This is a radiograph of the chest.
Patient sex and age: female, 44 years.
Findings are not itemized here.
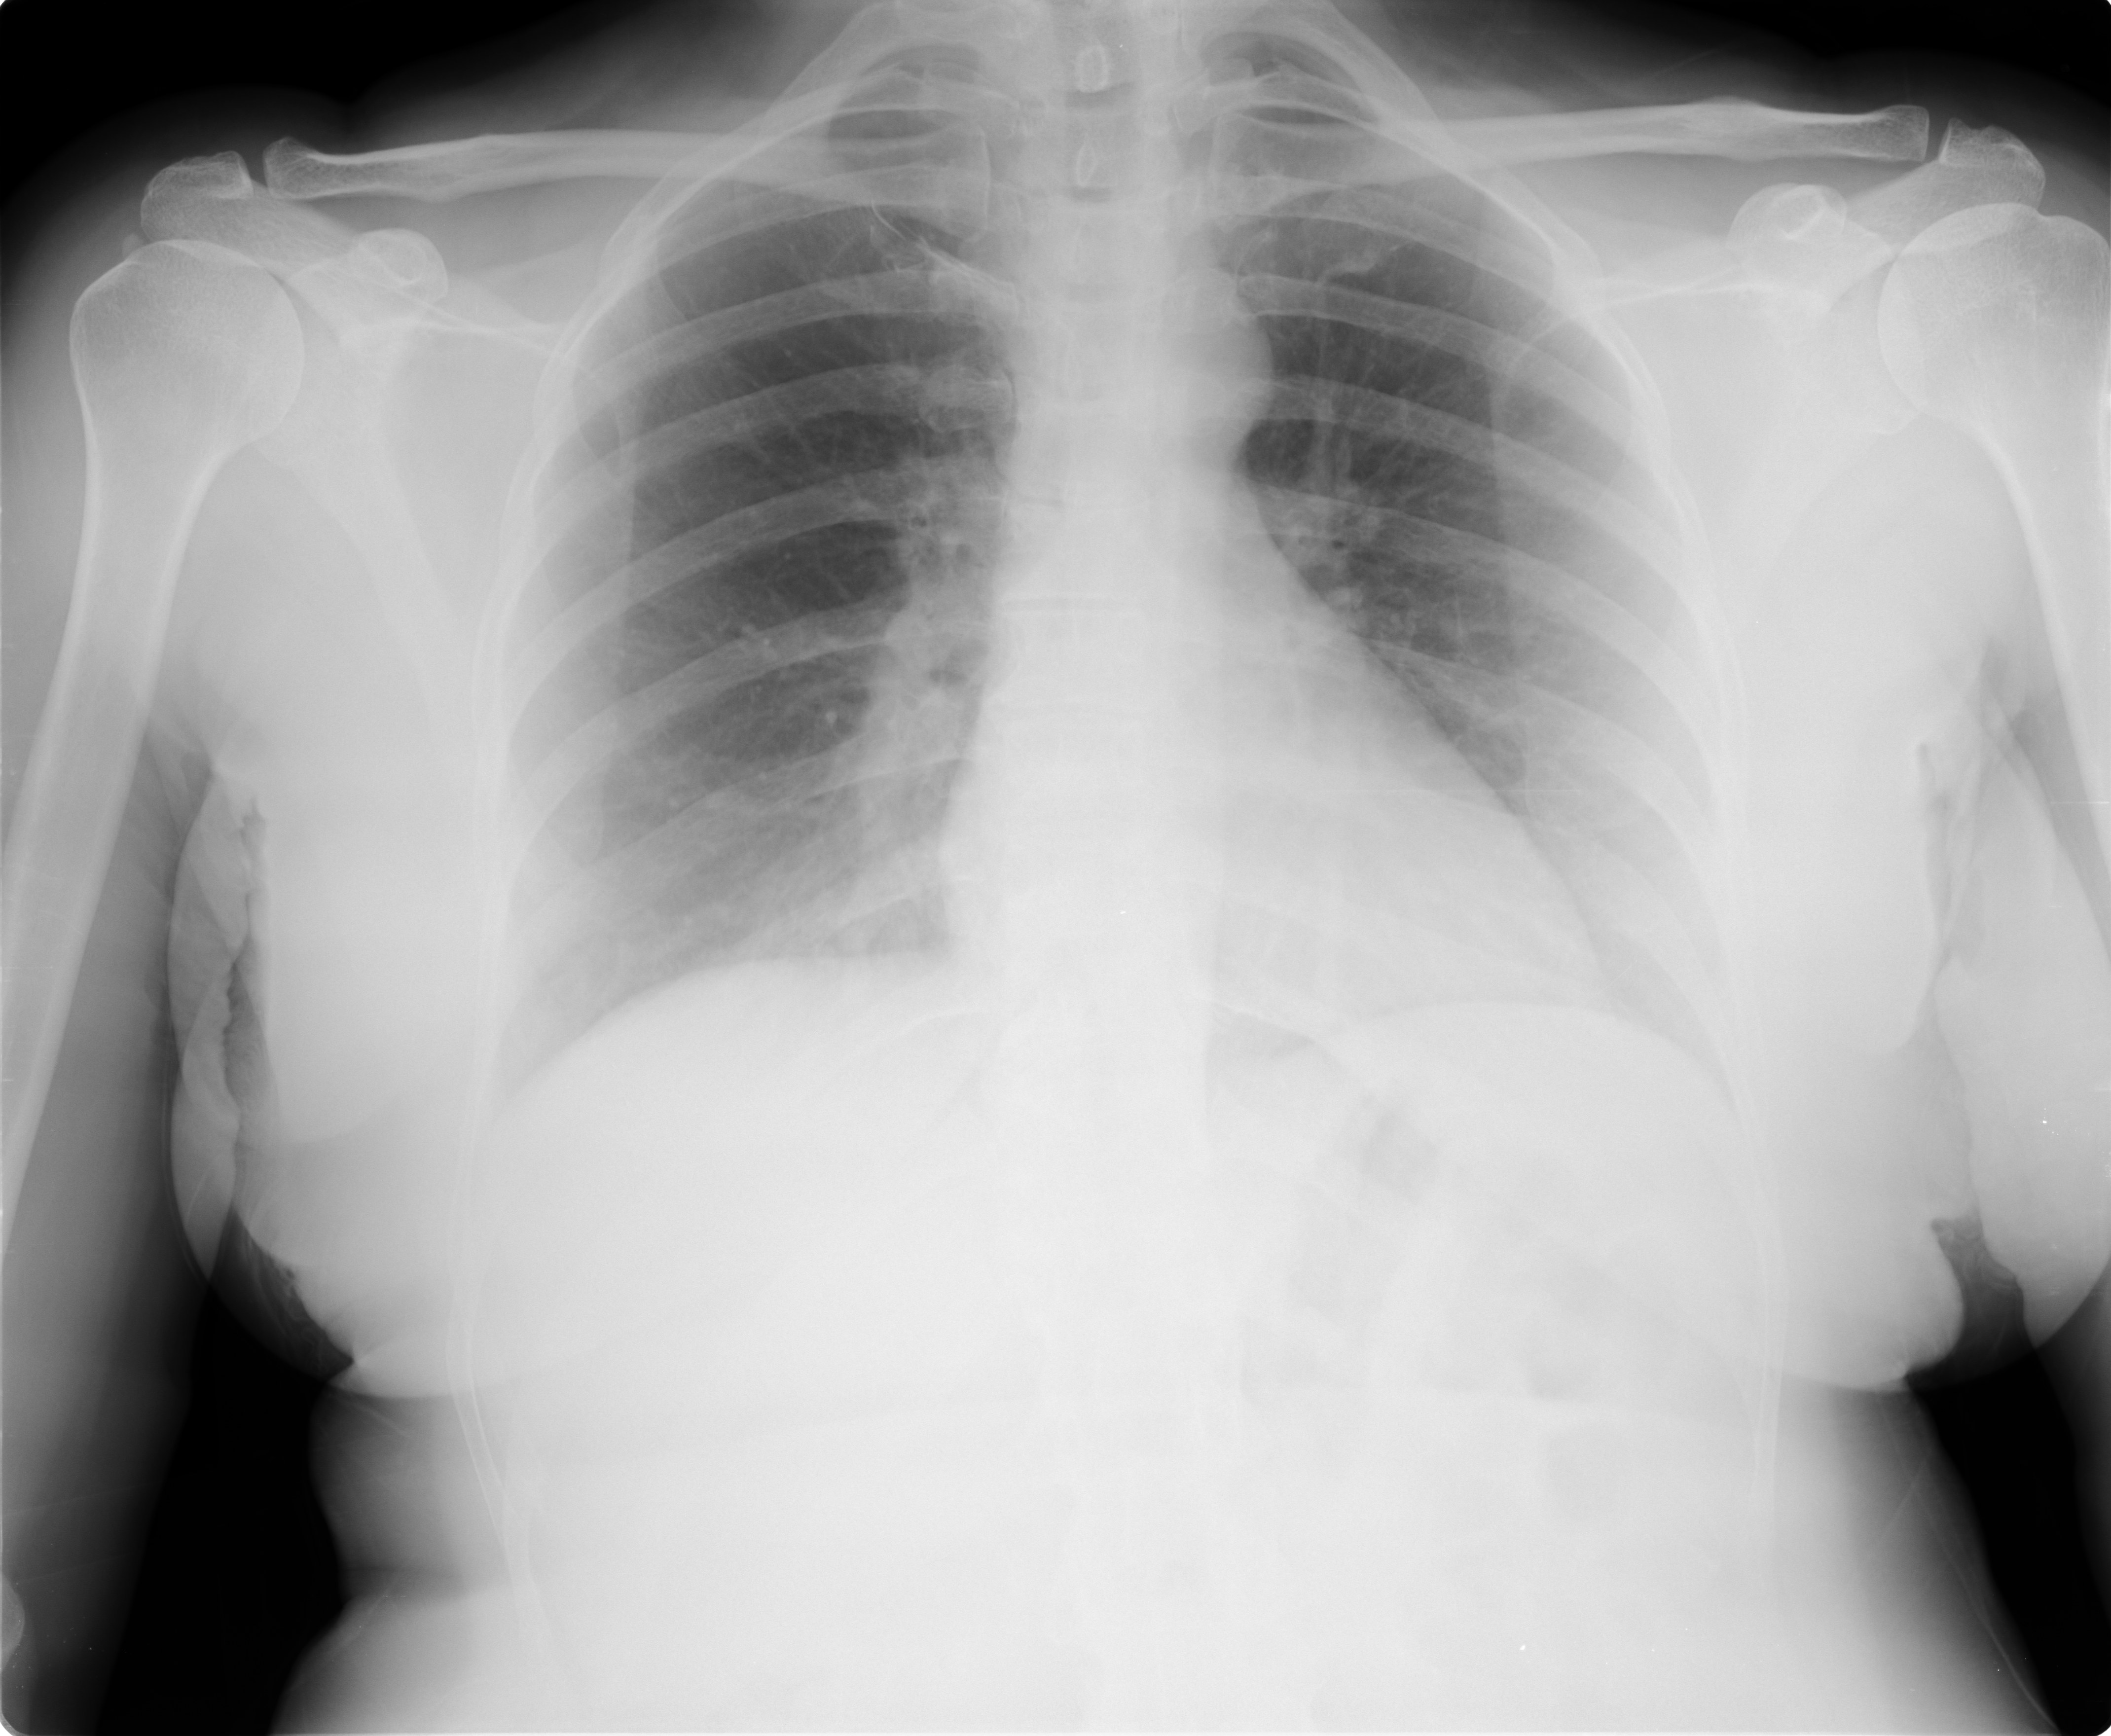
The patient tested positive for COVID-19 on a nasopharyngeal swab.
A radiological abnormality was recorded on review by radiologists.